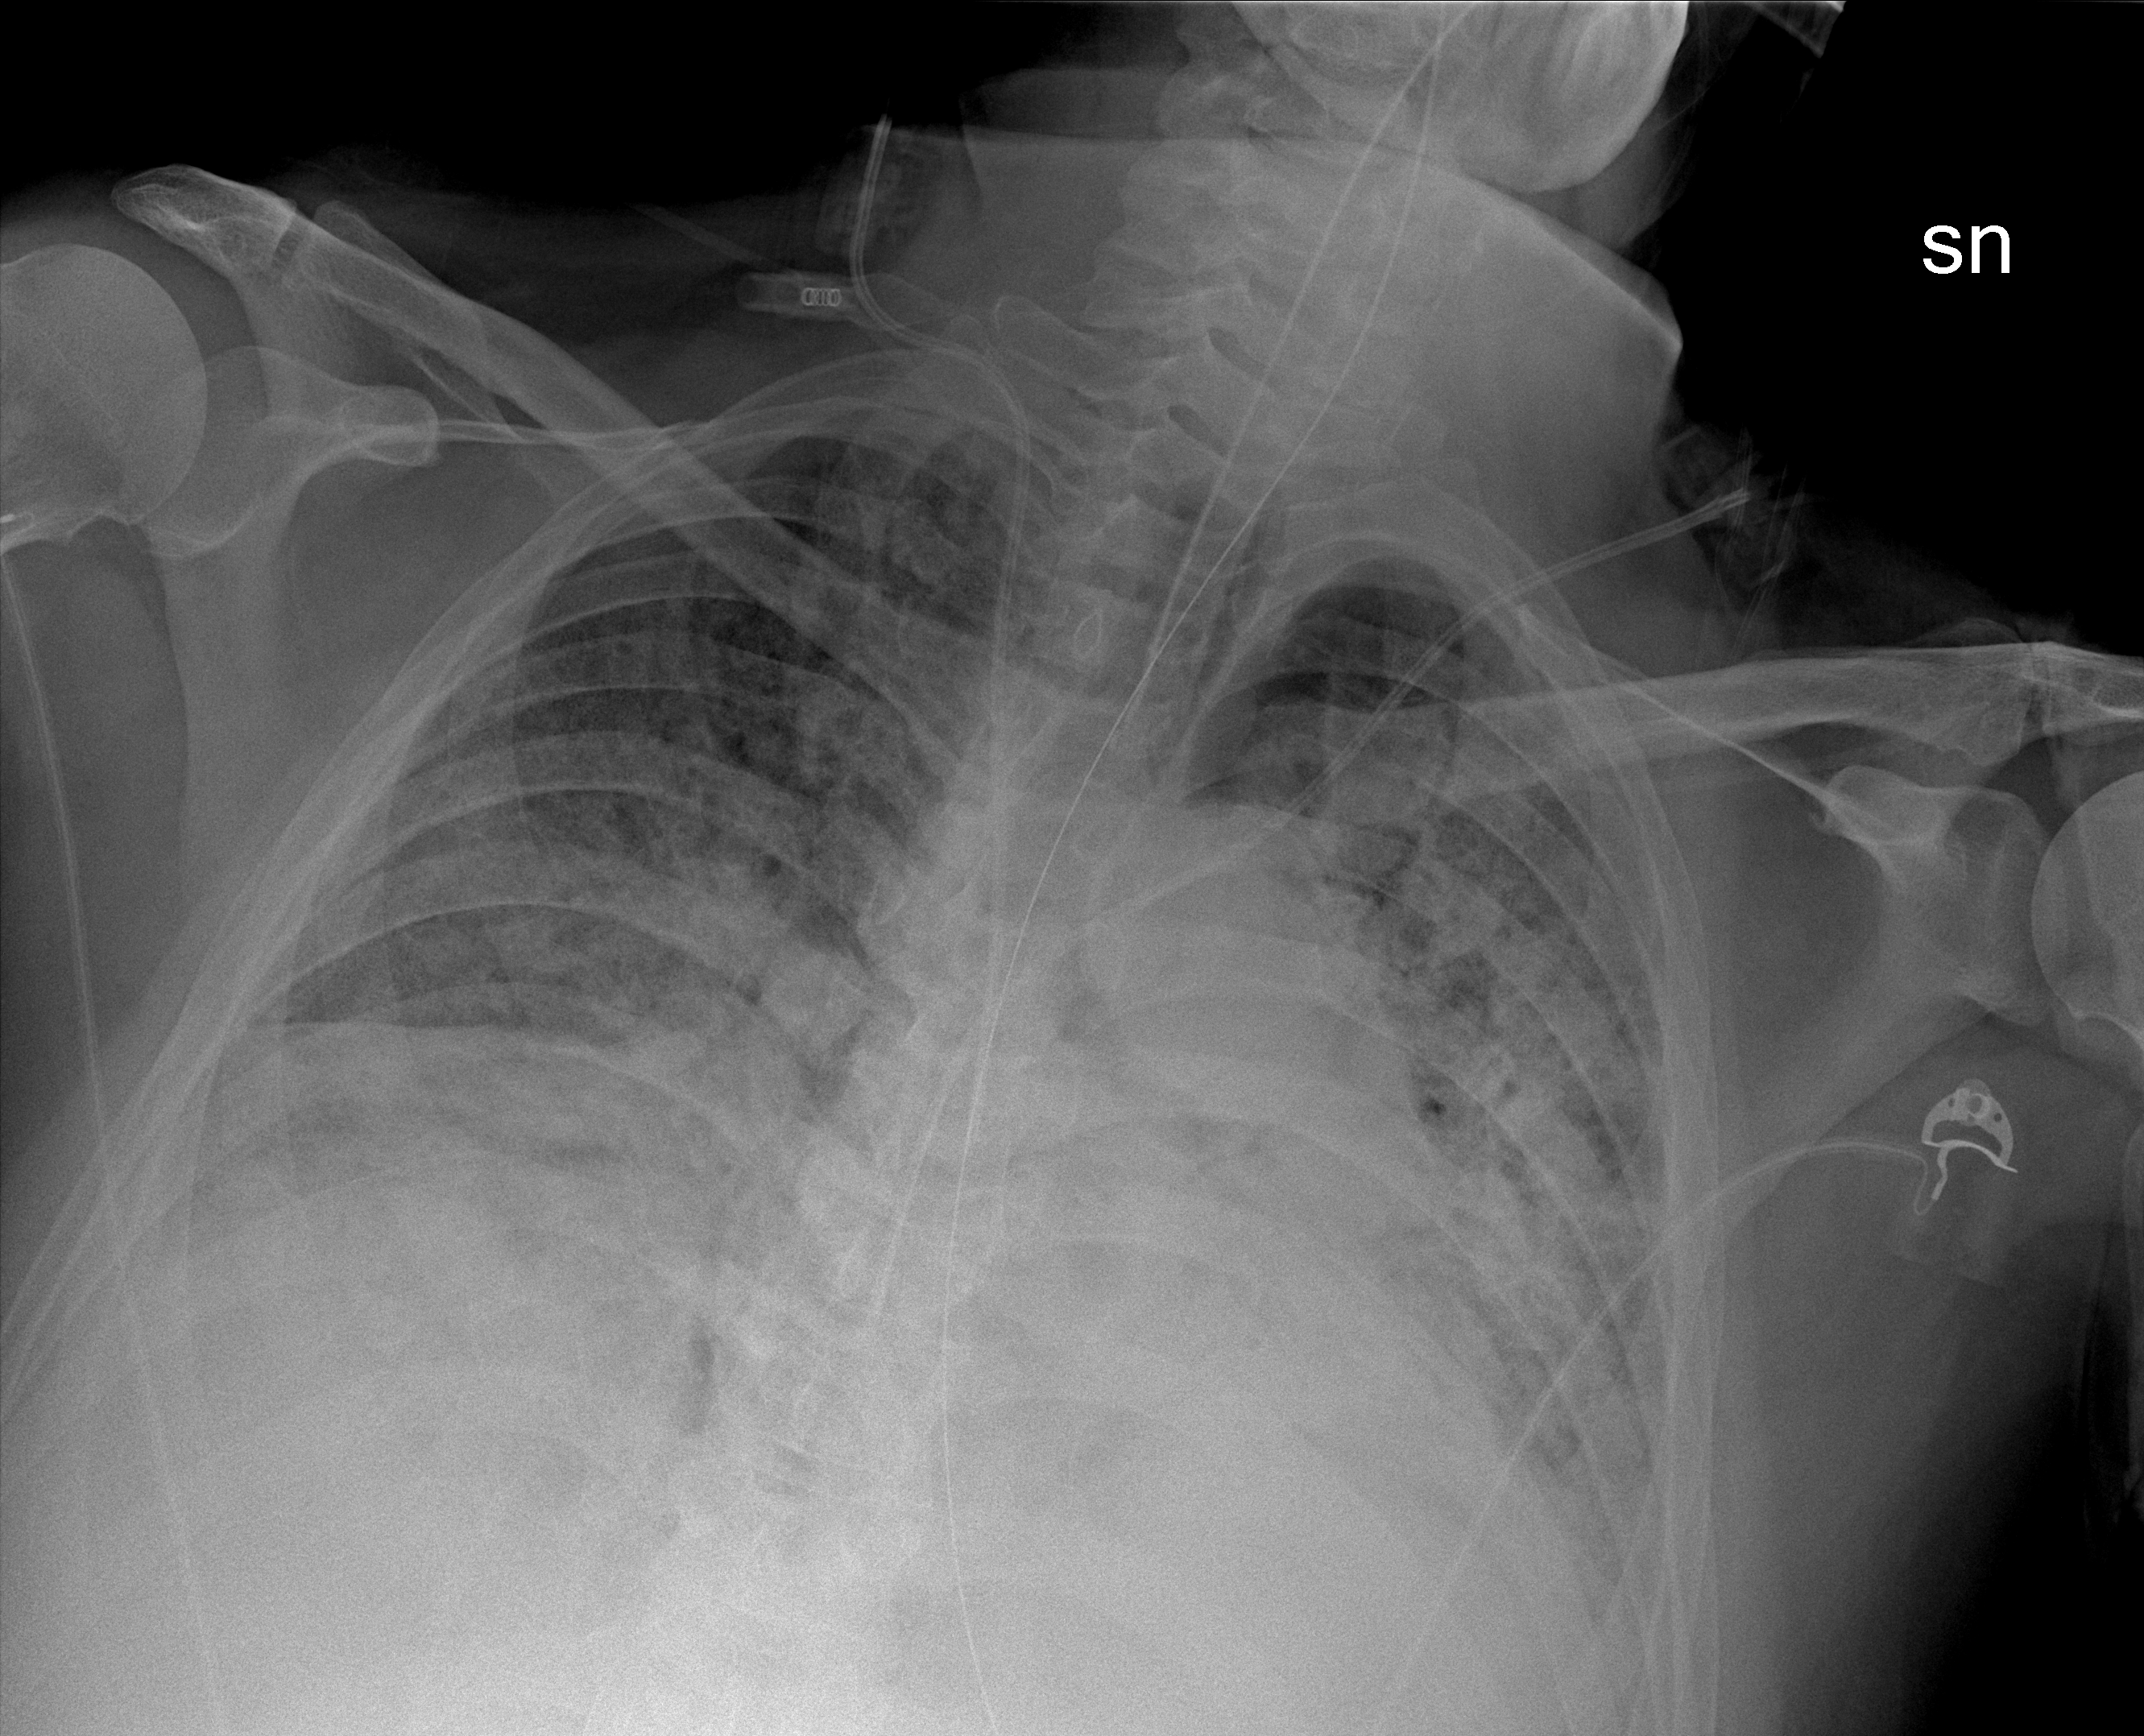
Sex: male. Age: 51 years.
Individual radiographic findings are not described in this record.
Examination: chest radiograph, single AP (anteroposterior) view.
Laboratory testing of a nasopharyngeal swab was positive for SARS-CoV-2.
A radiological abnormality was recorded on review by radiologists.